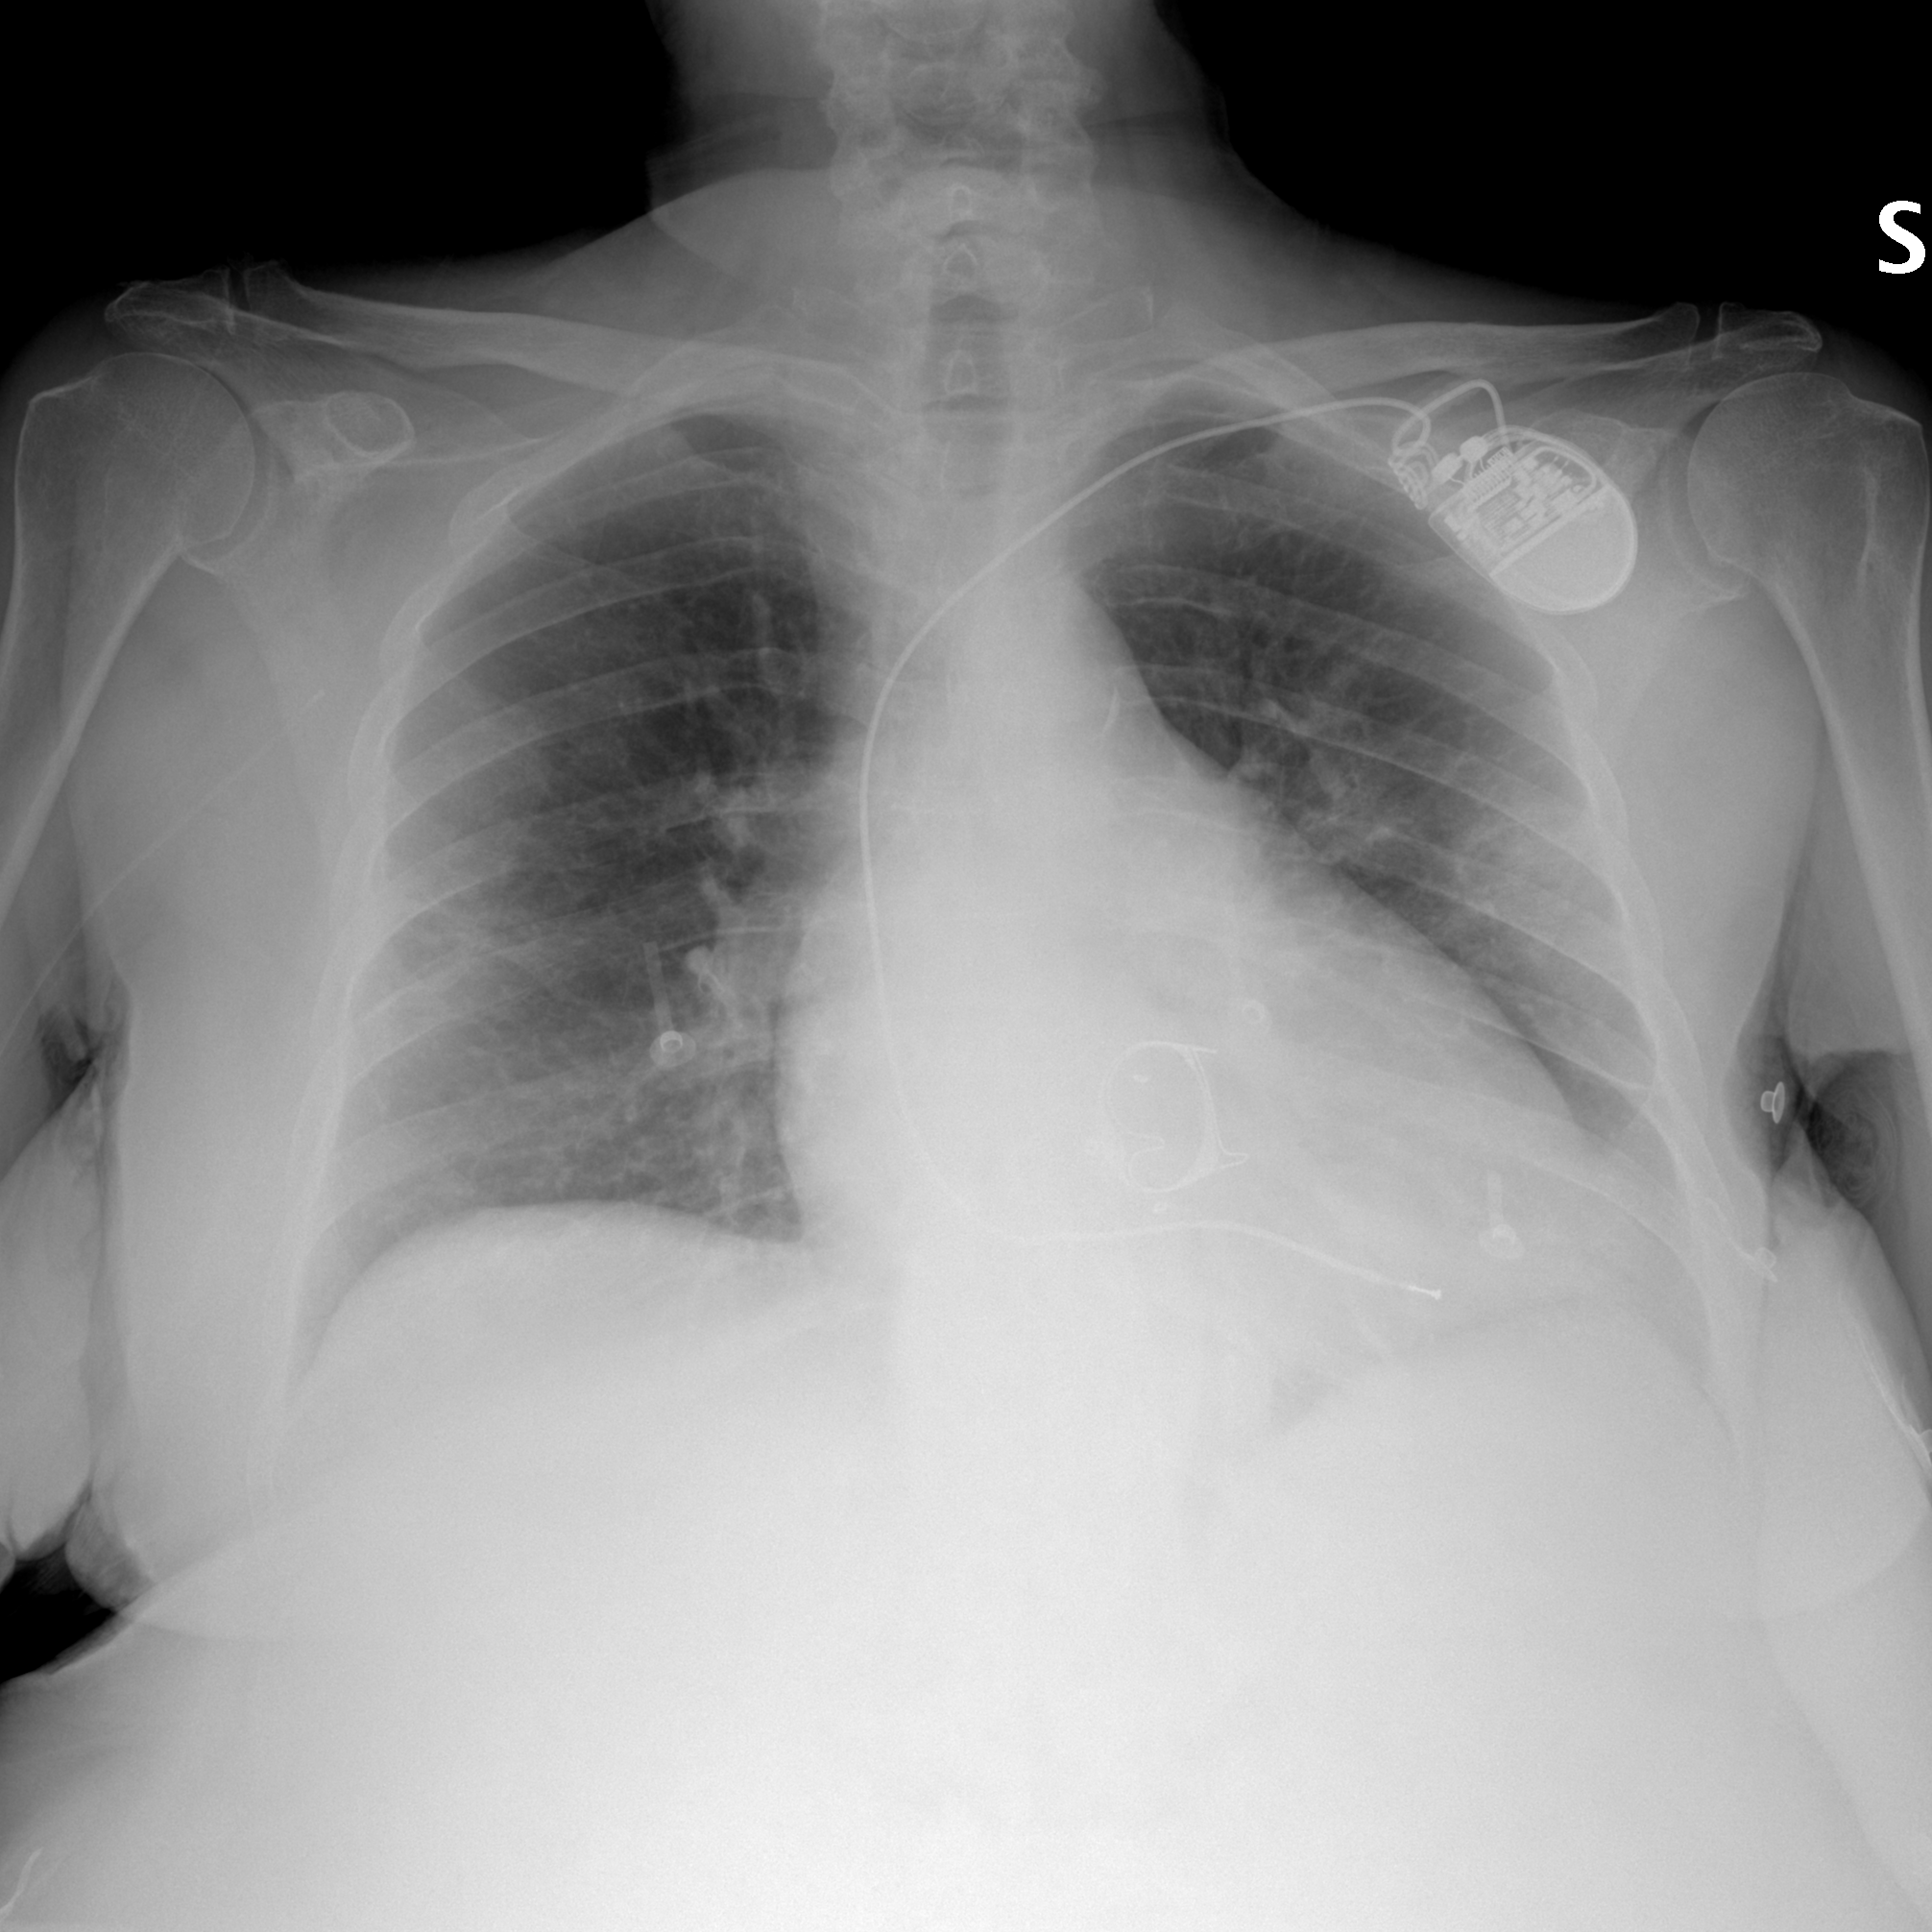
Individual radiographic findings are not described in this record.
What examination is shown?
Chest radiograph, AP (anteroposterior) view.
The nasopharyngeal swab was positive for SARS-CoV-2.